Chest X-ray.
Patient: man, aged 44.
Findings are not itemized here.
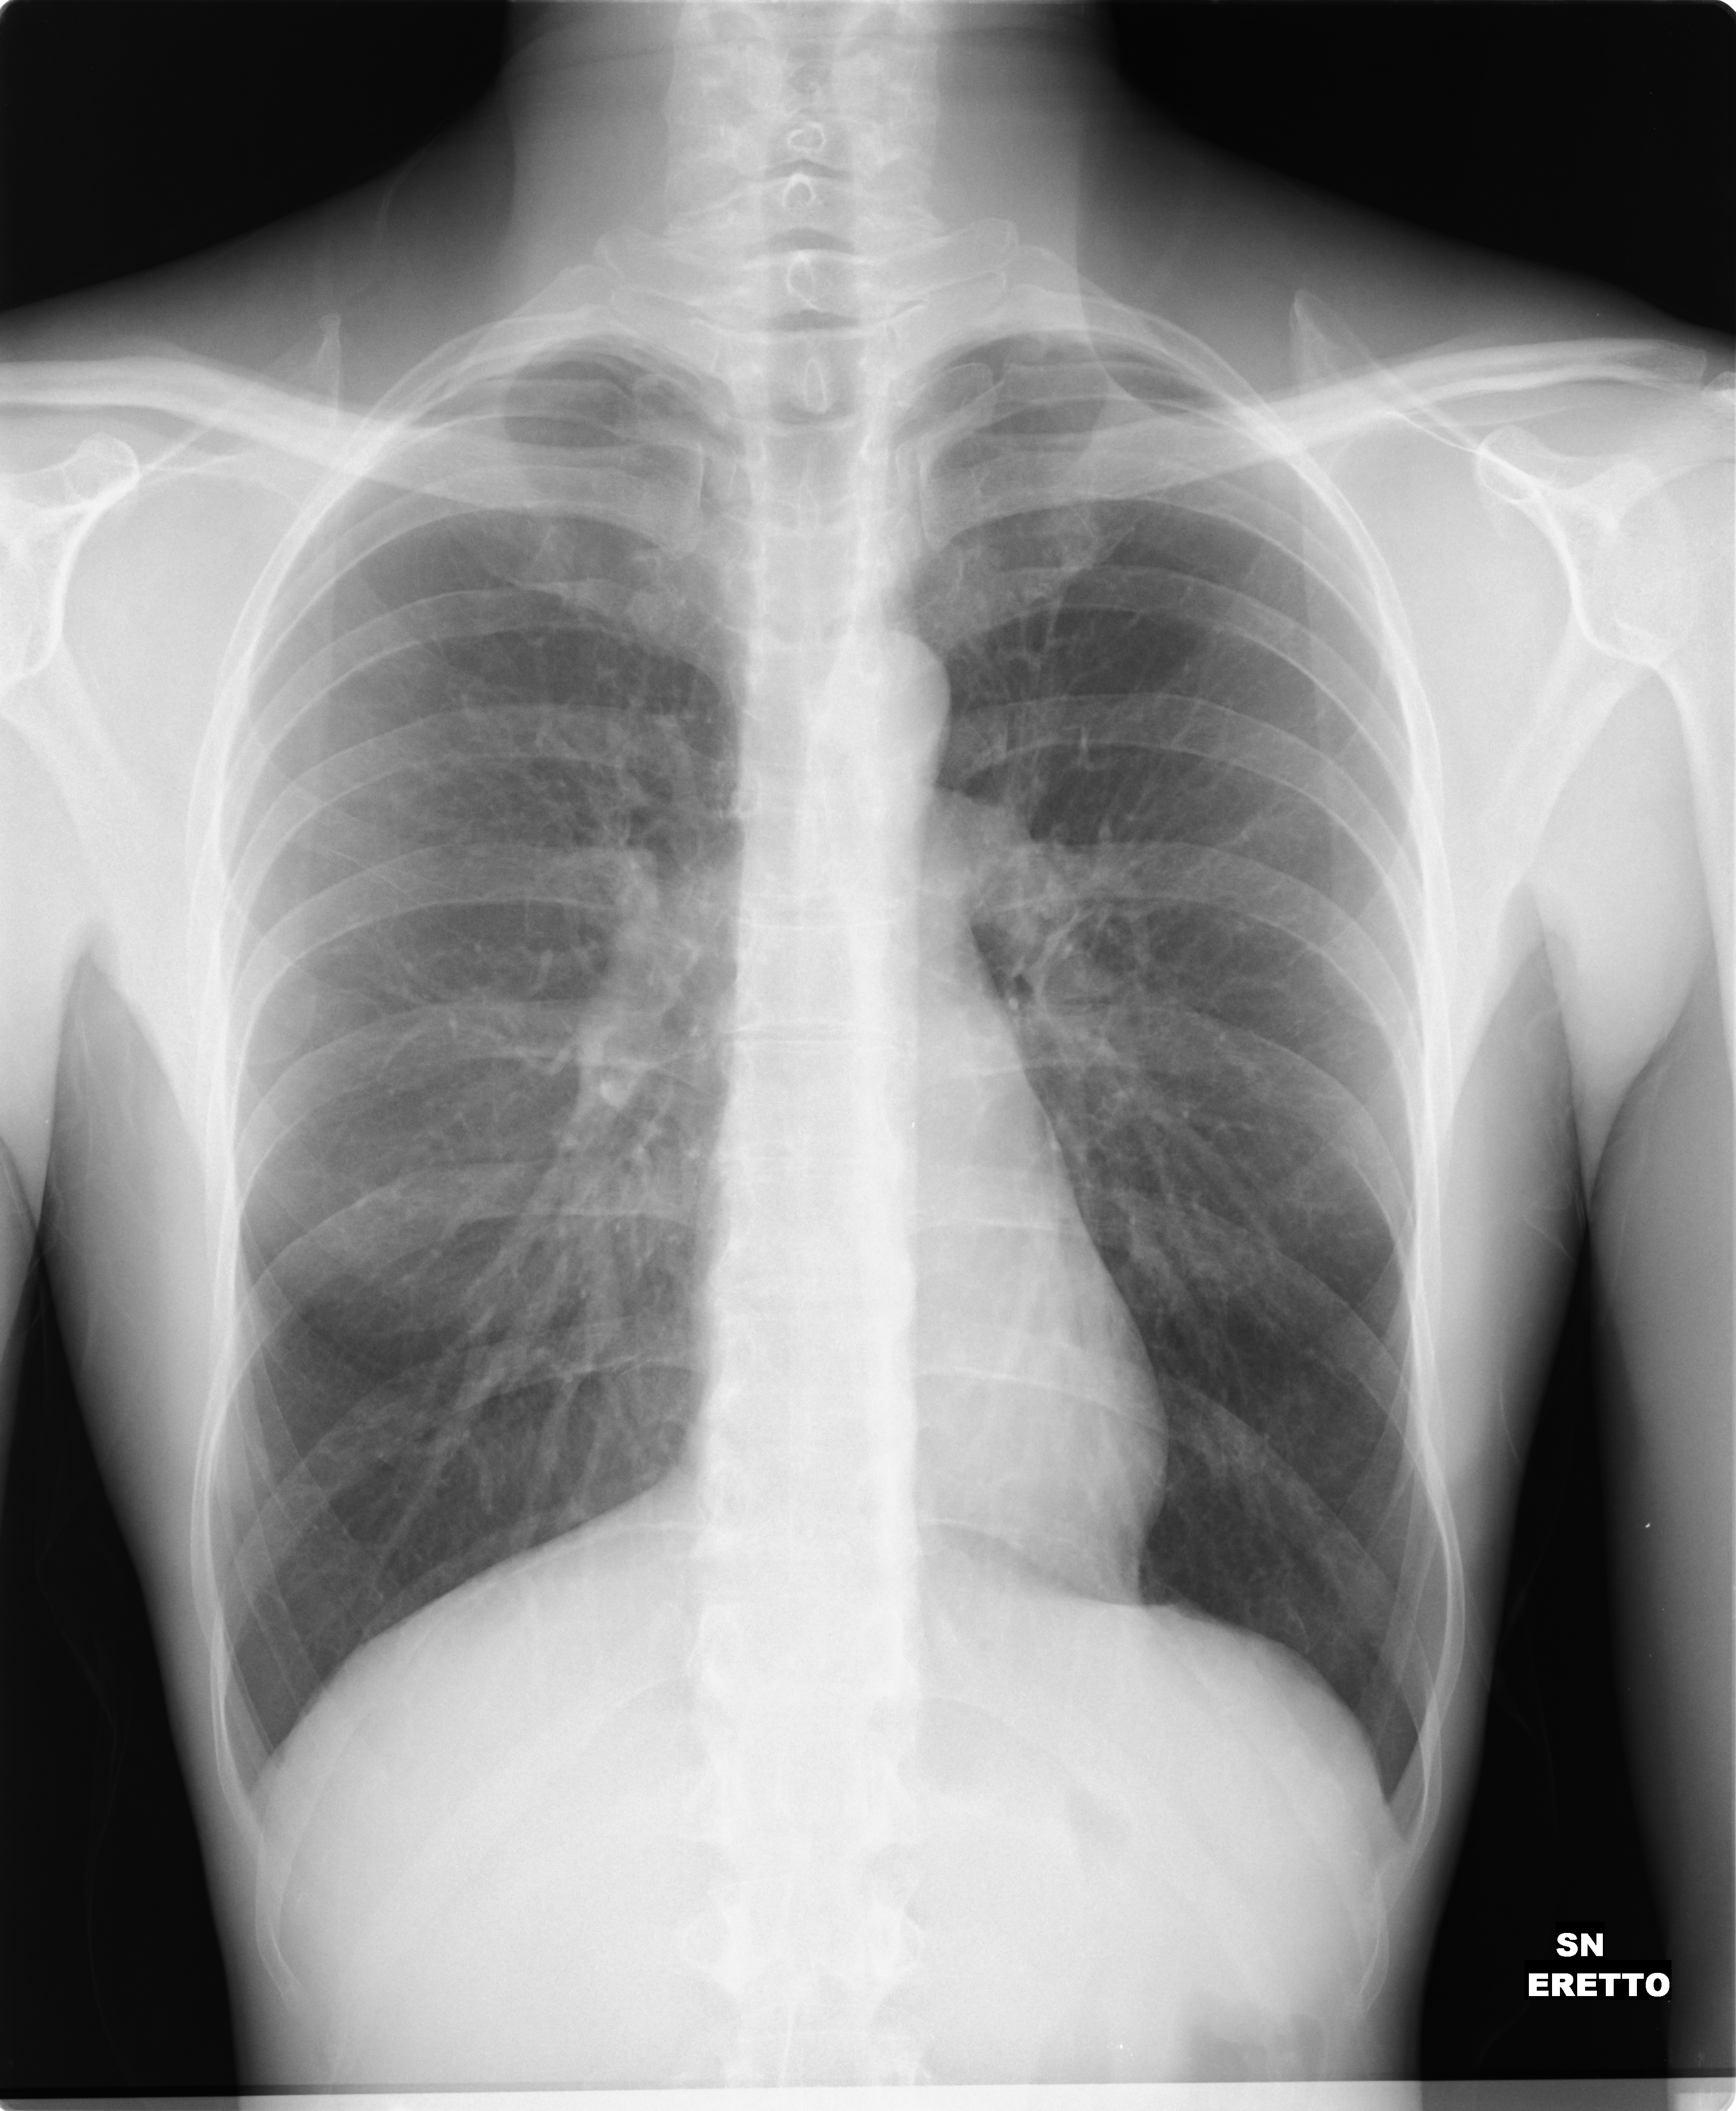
The patient tested negative for COVID-19 on a nasopharyngeal swab.
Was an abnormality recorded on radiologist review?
No. On radiologist review, no apparent lung pathology was seen.